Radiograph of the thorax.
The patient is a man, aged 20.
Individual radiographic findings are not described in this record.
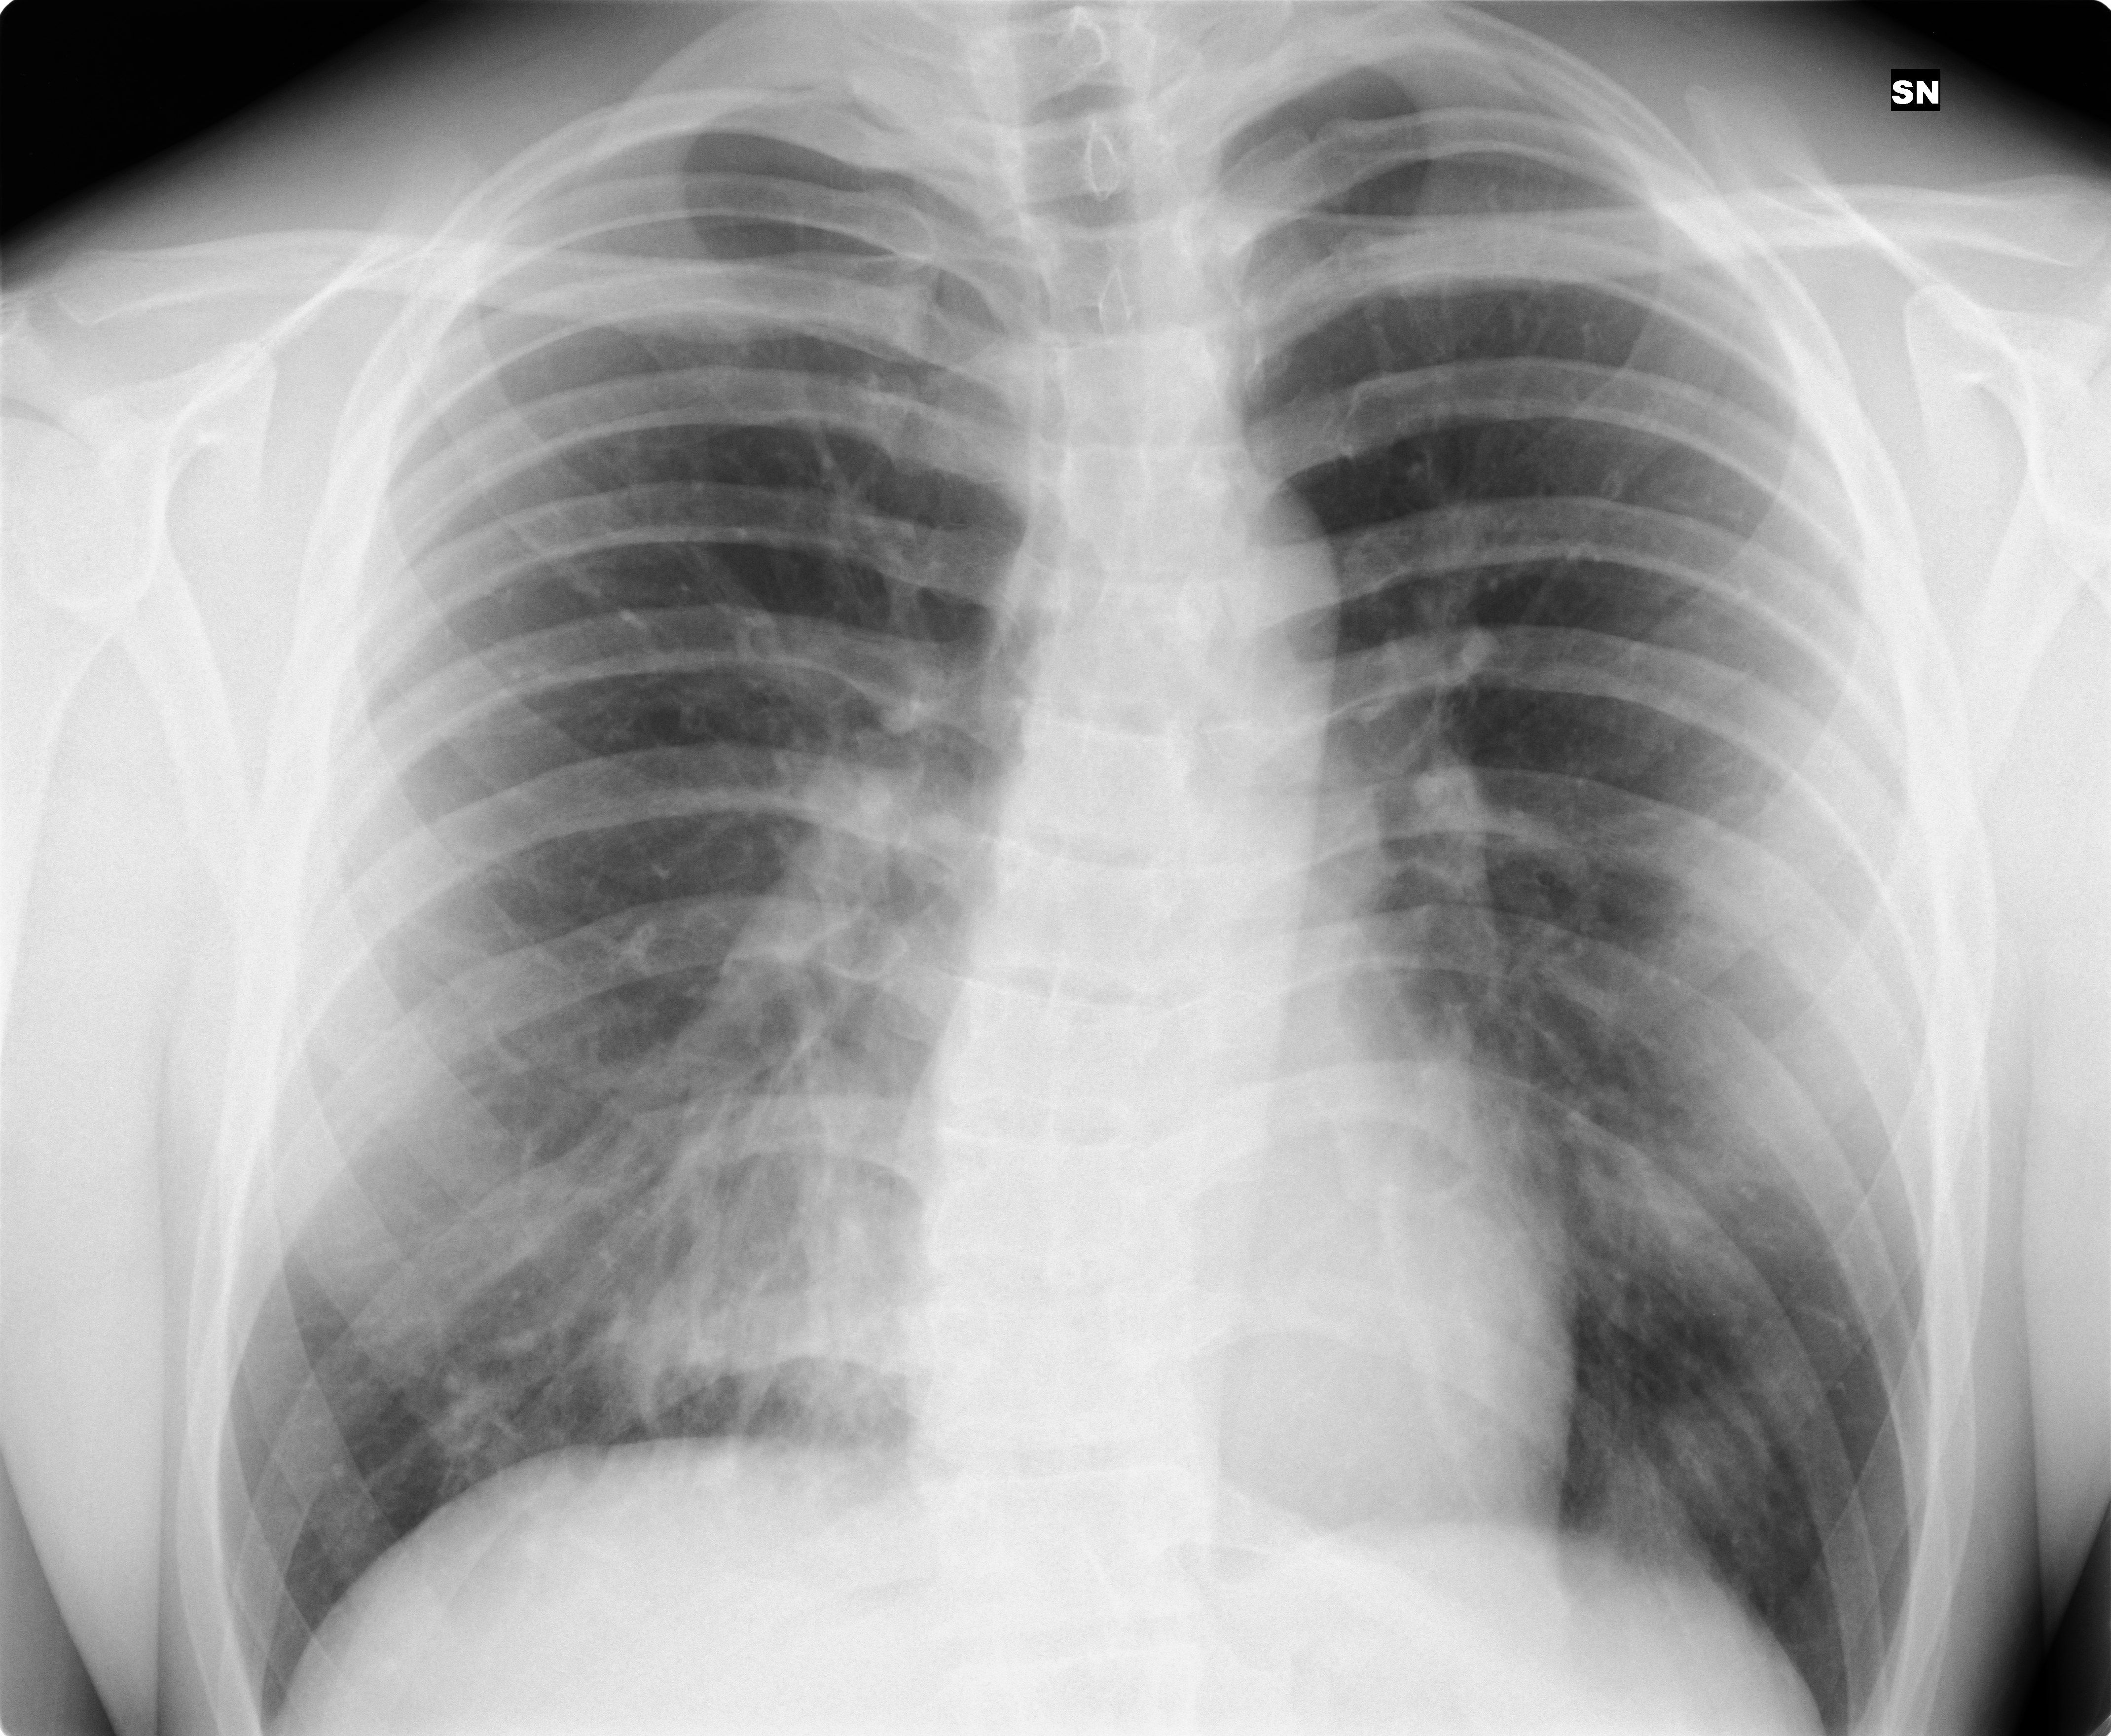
LABORATORY (SARS-CoV-2, nasopharyngeal swab):
Negative.
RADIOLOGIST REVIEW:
Abnormal (finding recorded).